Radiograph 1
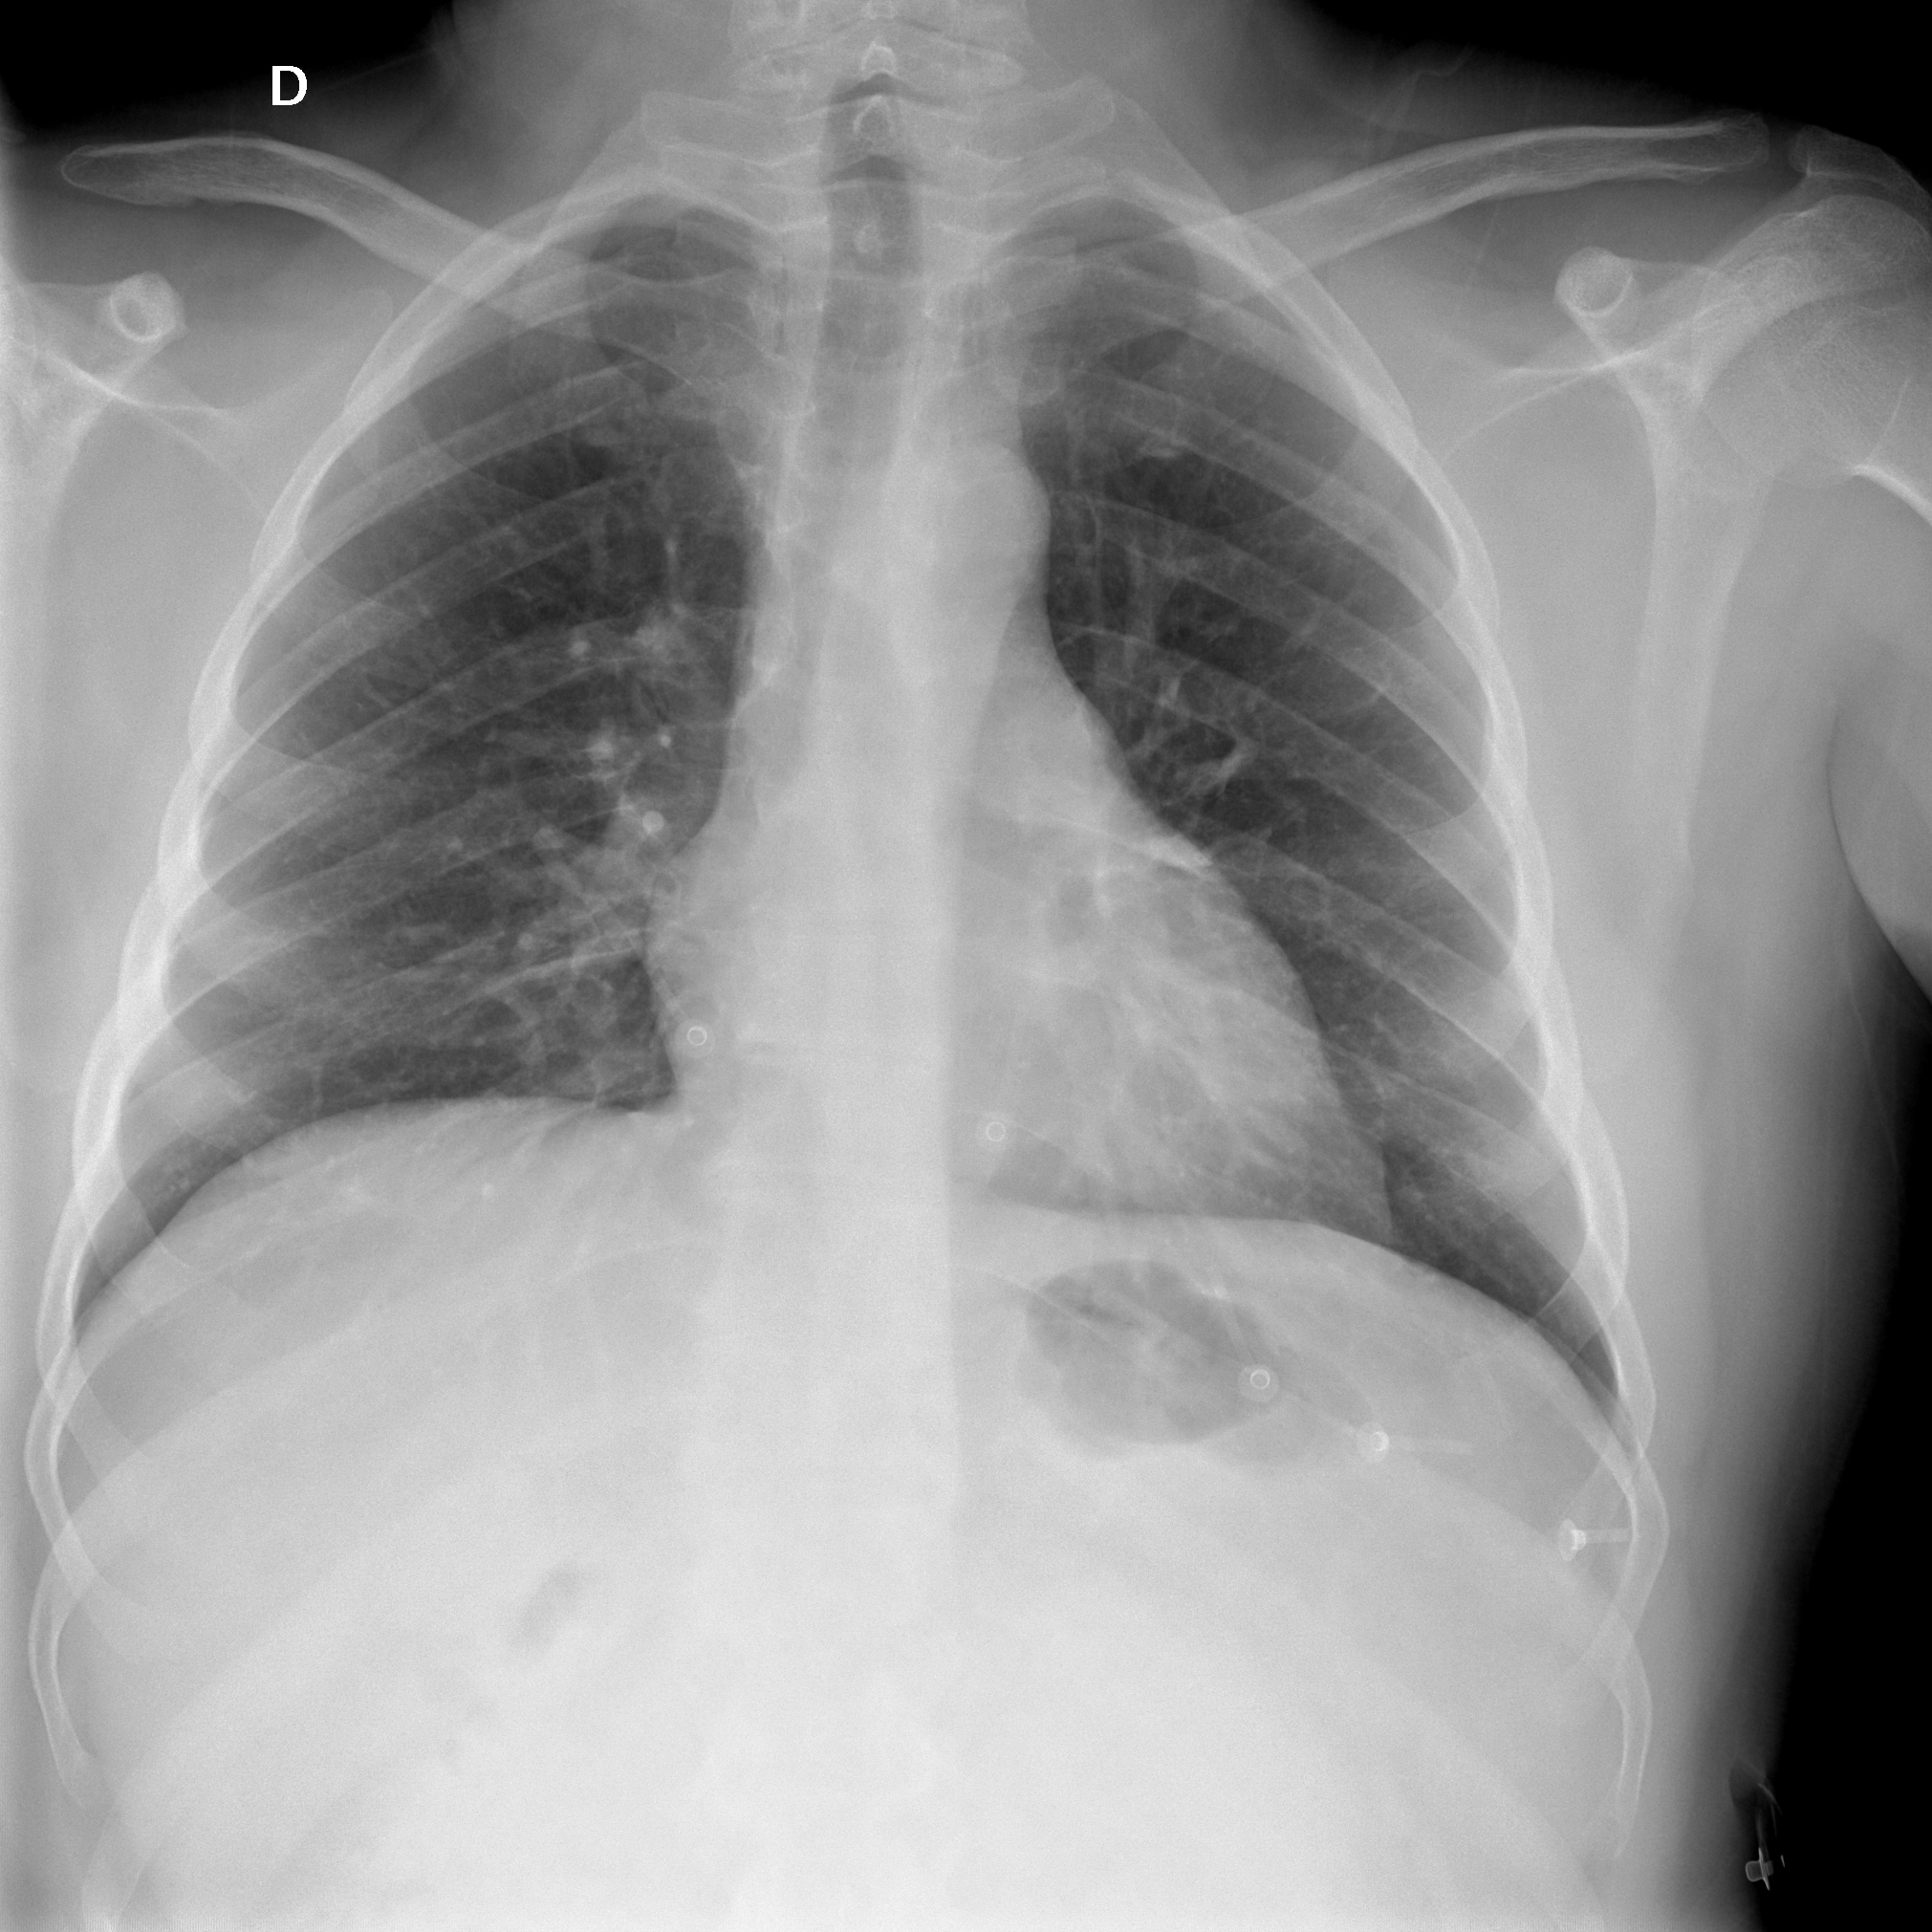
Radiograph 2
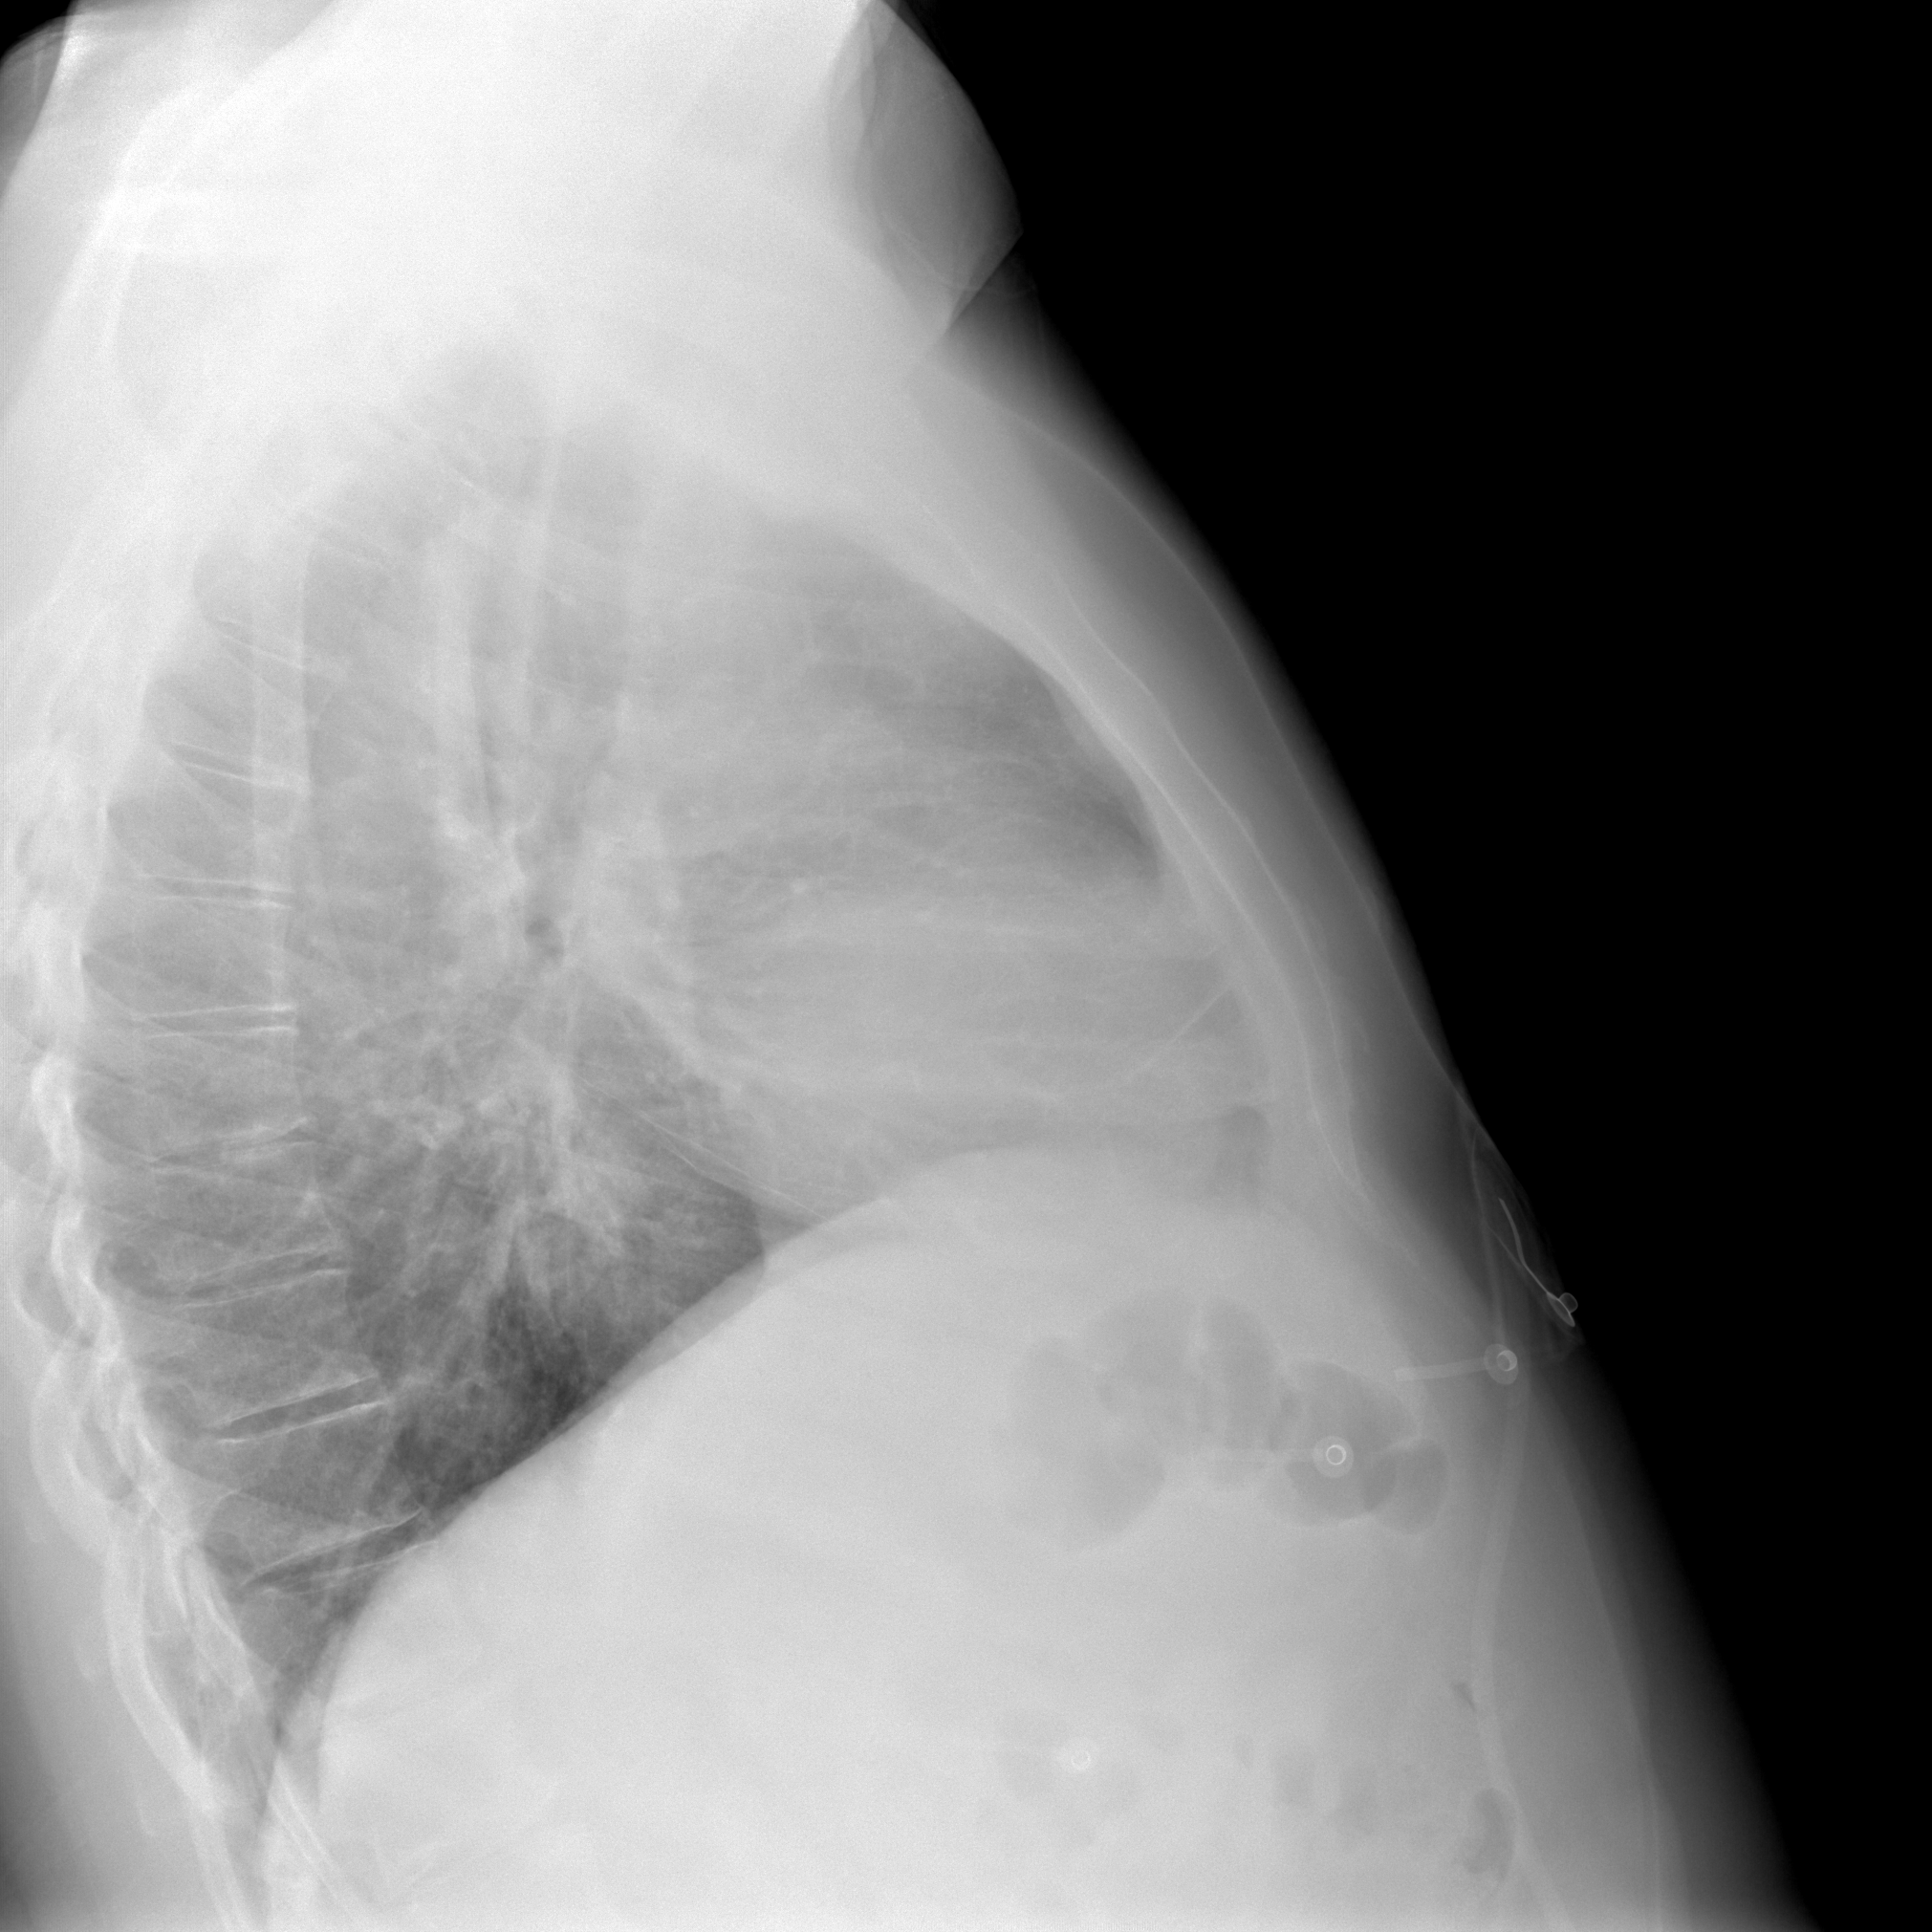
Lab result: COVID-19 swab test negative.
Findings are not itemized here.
Examination: chest radiography. Views: PA (Radiograph 1), lateral (Radiograph 2).
The examination was labelled as showing no apparent lung abnormality.